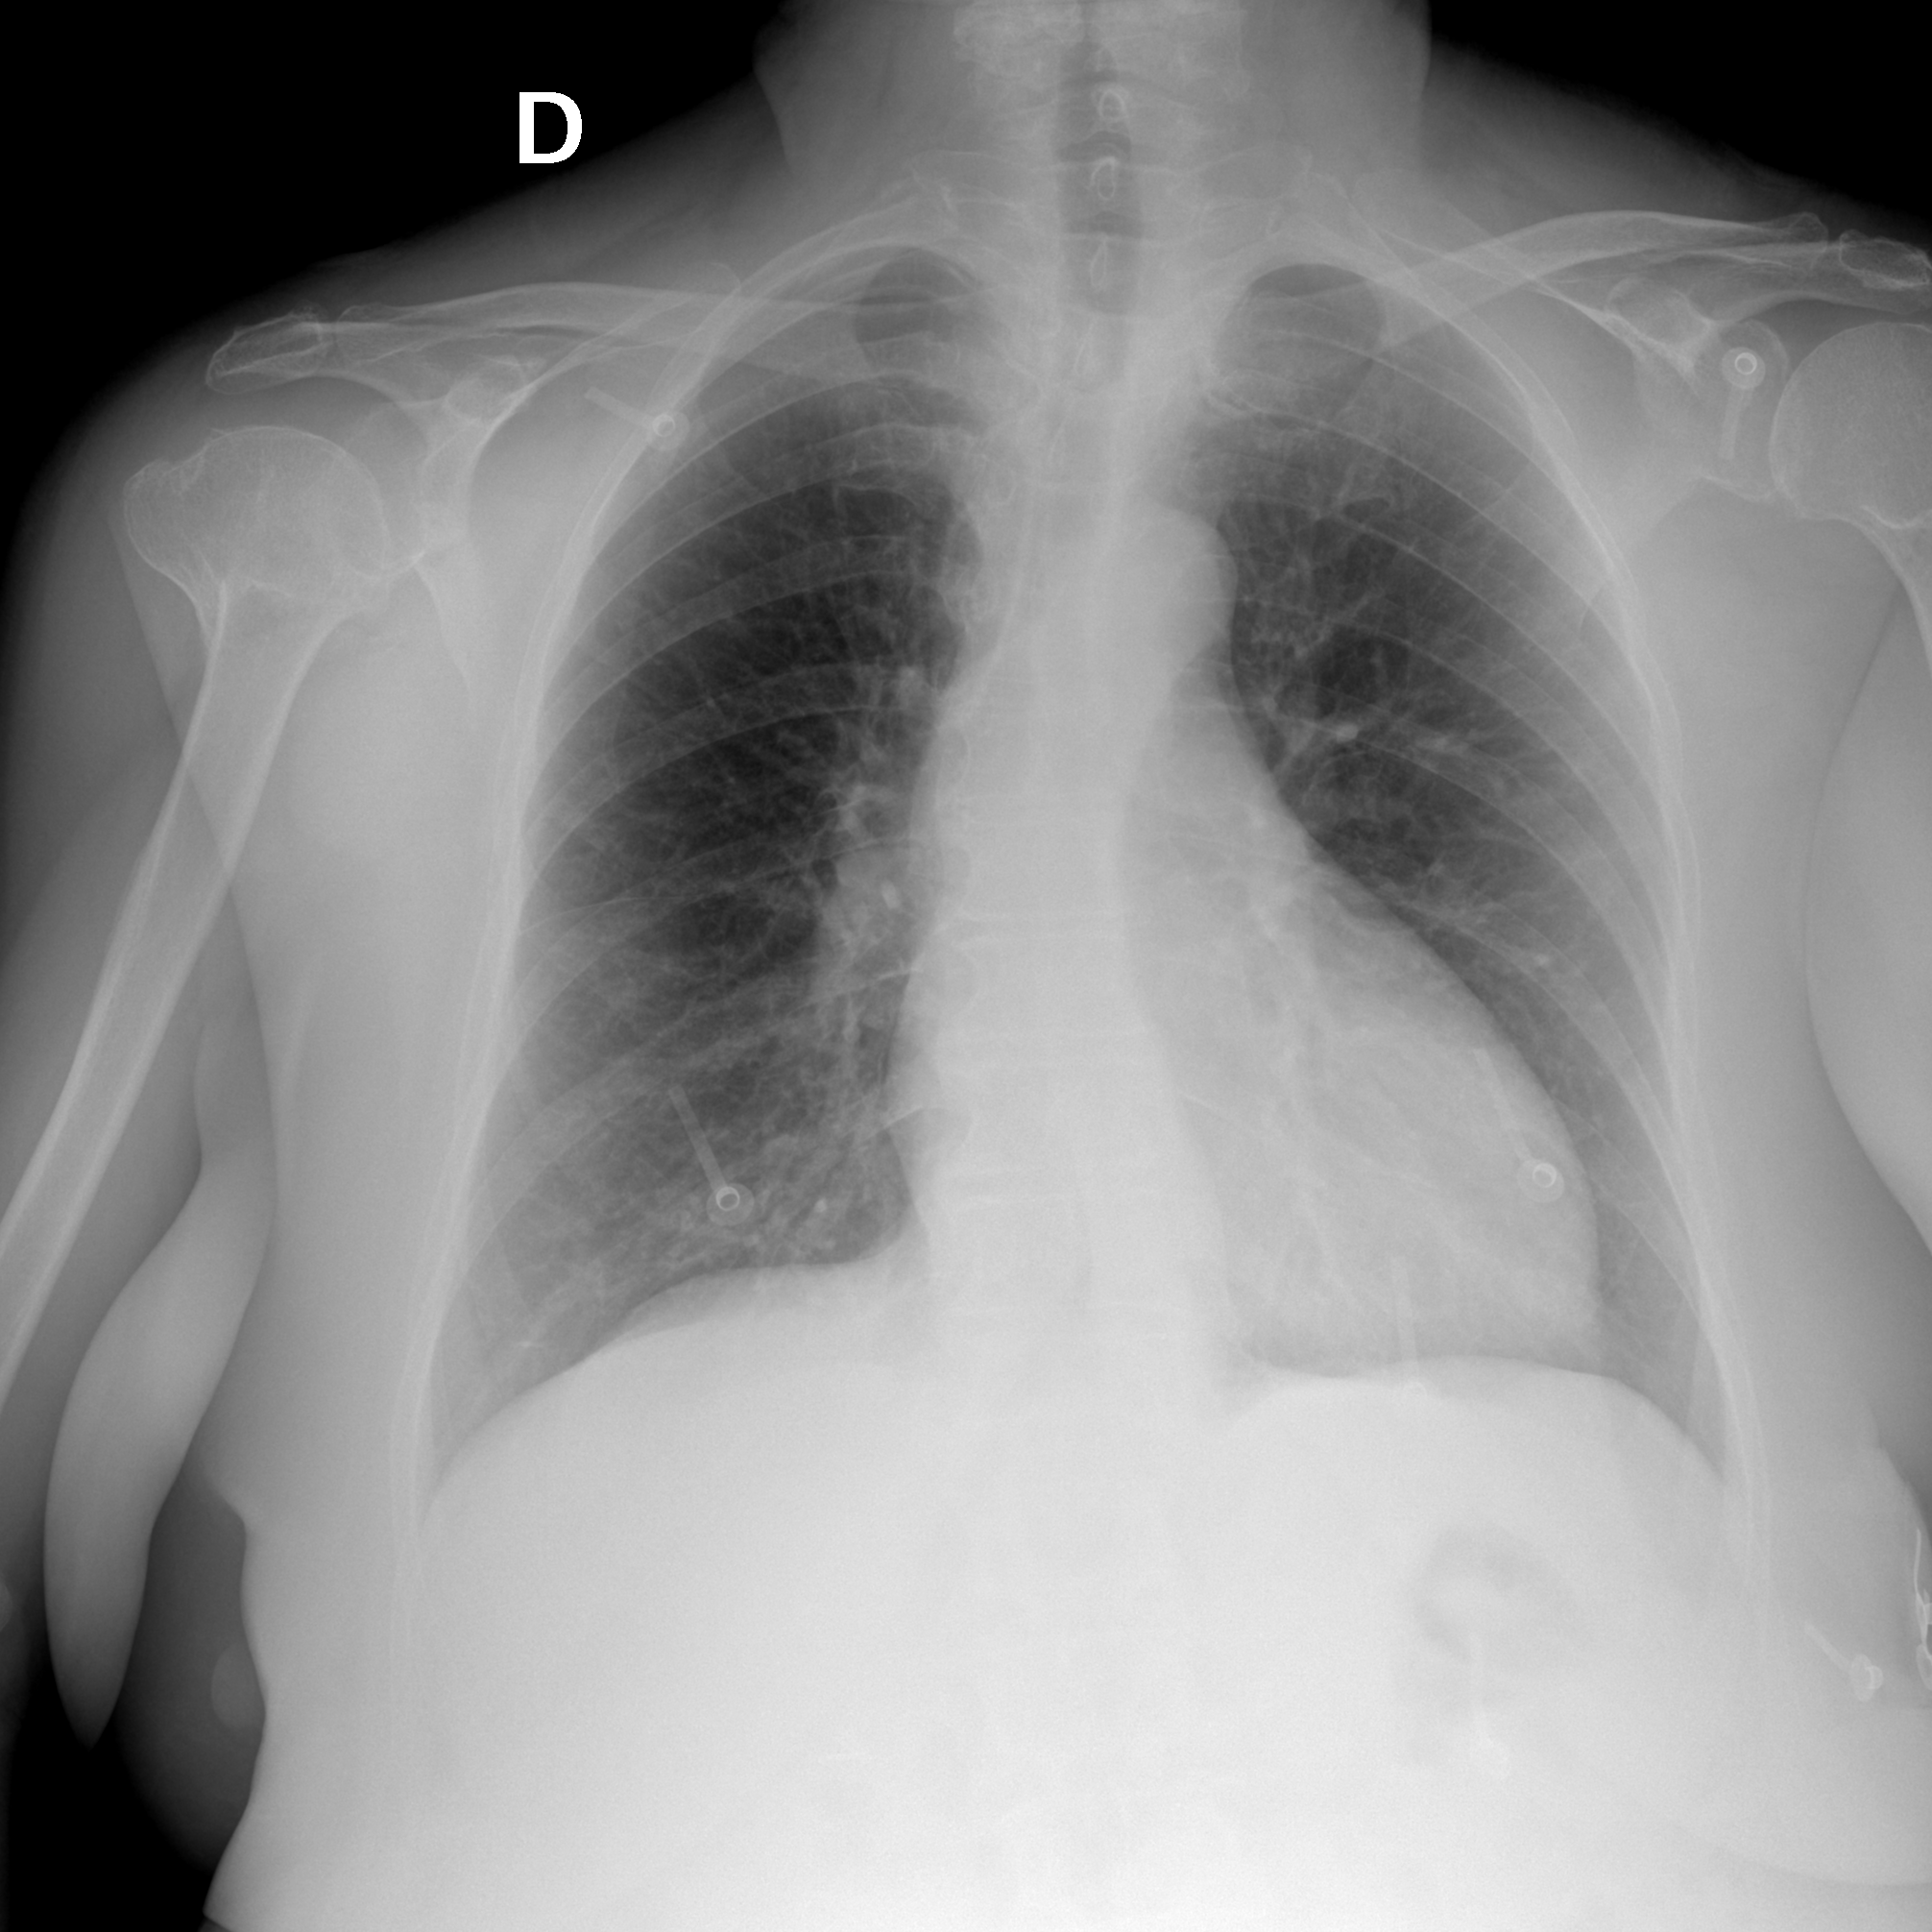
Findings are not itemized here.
Examination: chest X-ray
Projection: AP (anteroposterior)
COVID-19 swab: positive